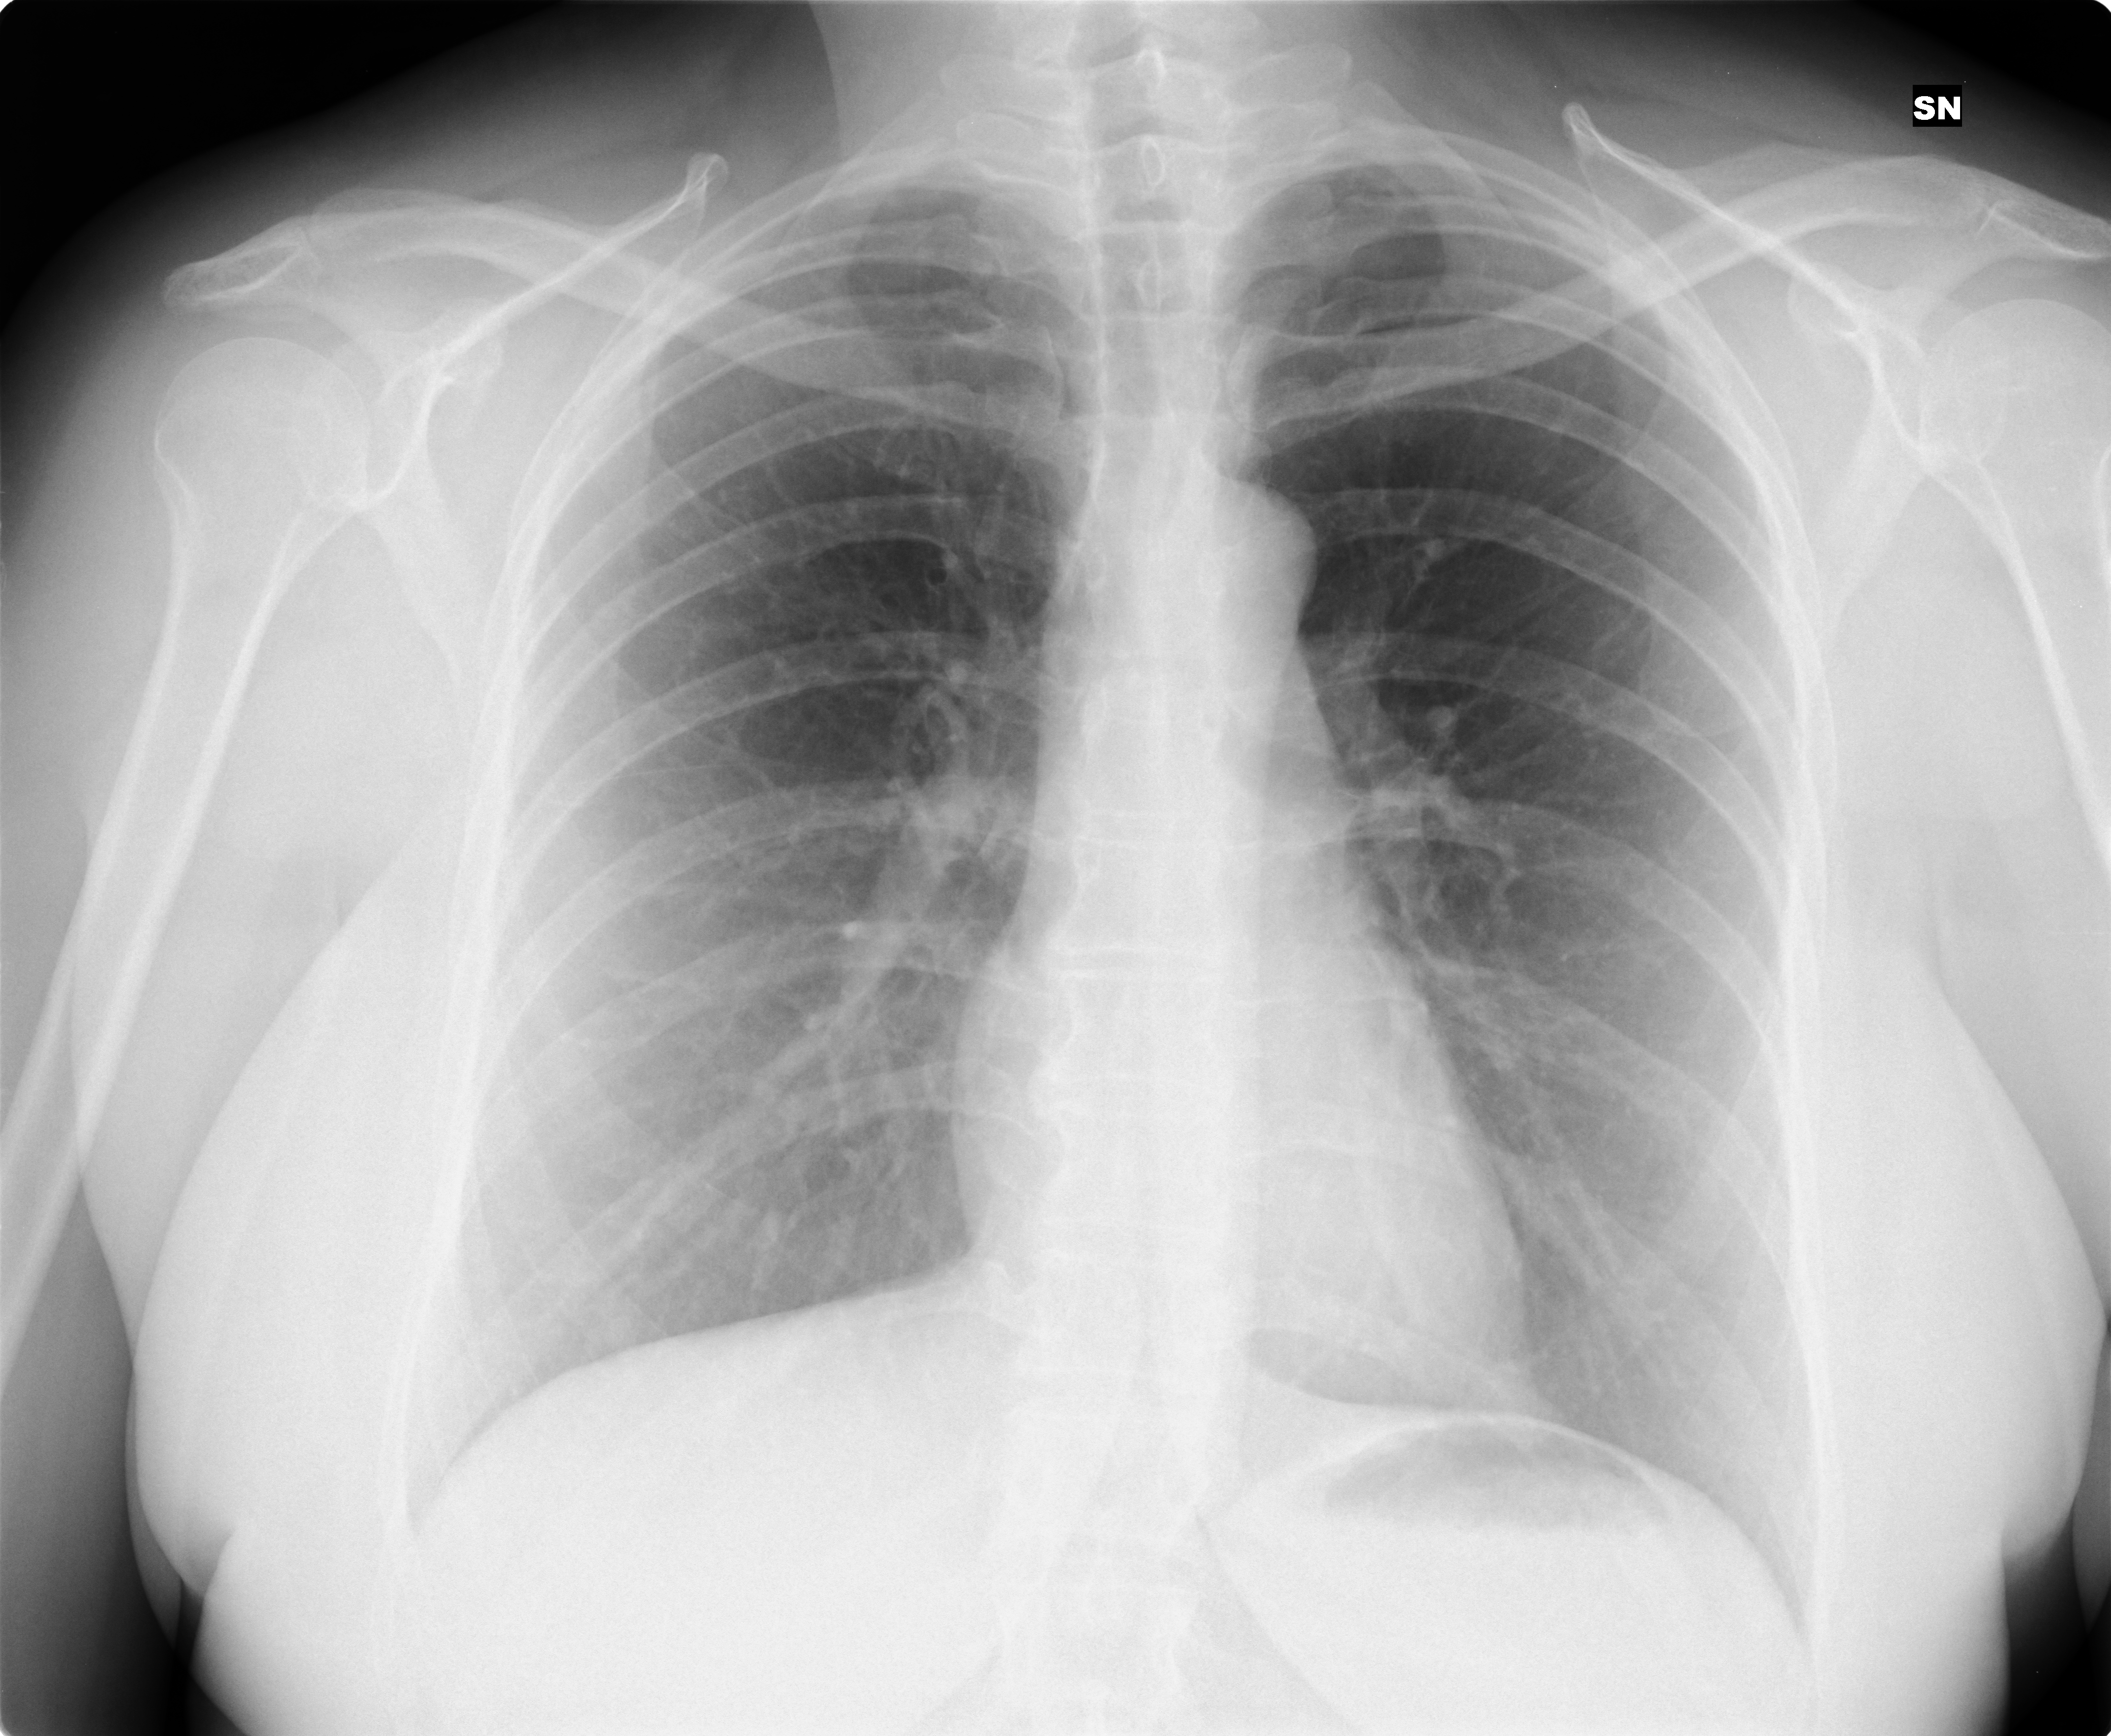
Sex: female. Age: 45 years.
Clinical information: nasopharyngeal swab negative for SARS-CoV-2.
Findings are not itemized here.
Examination: chest radiograph.
Radiologists recorded no apparent lung abnormality.